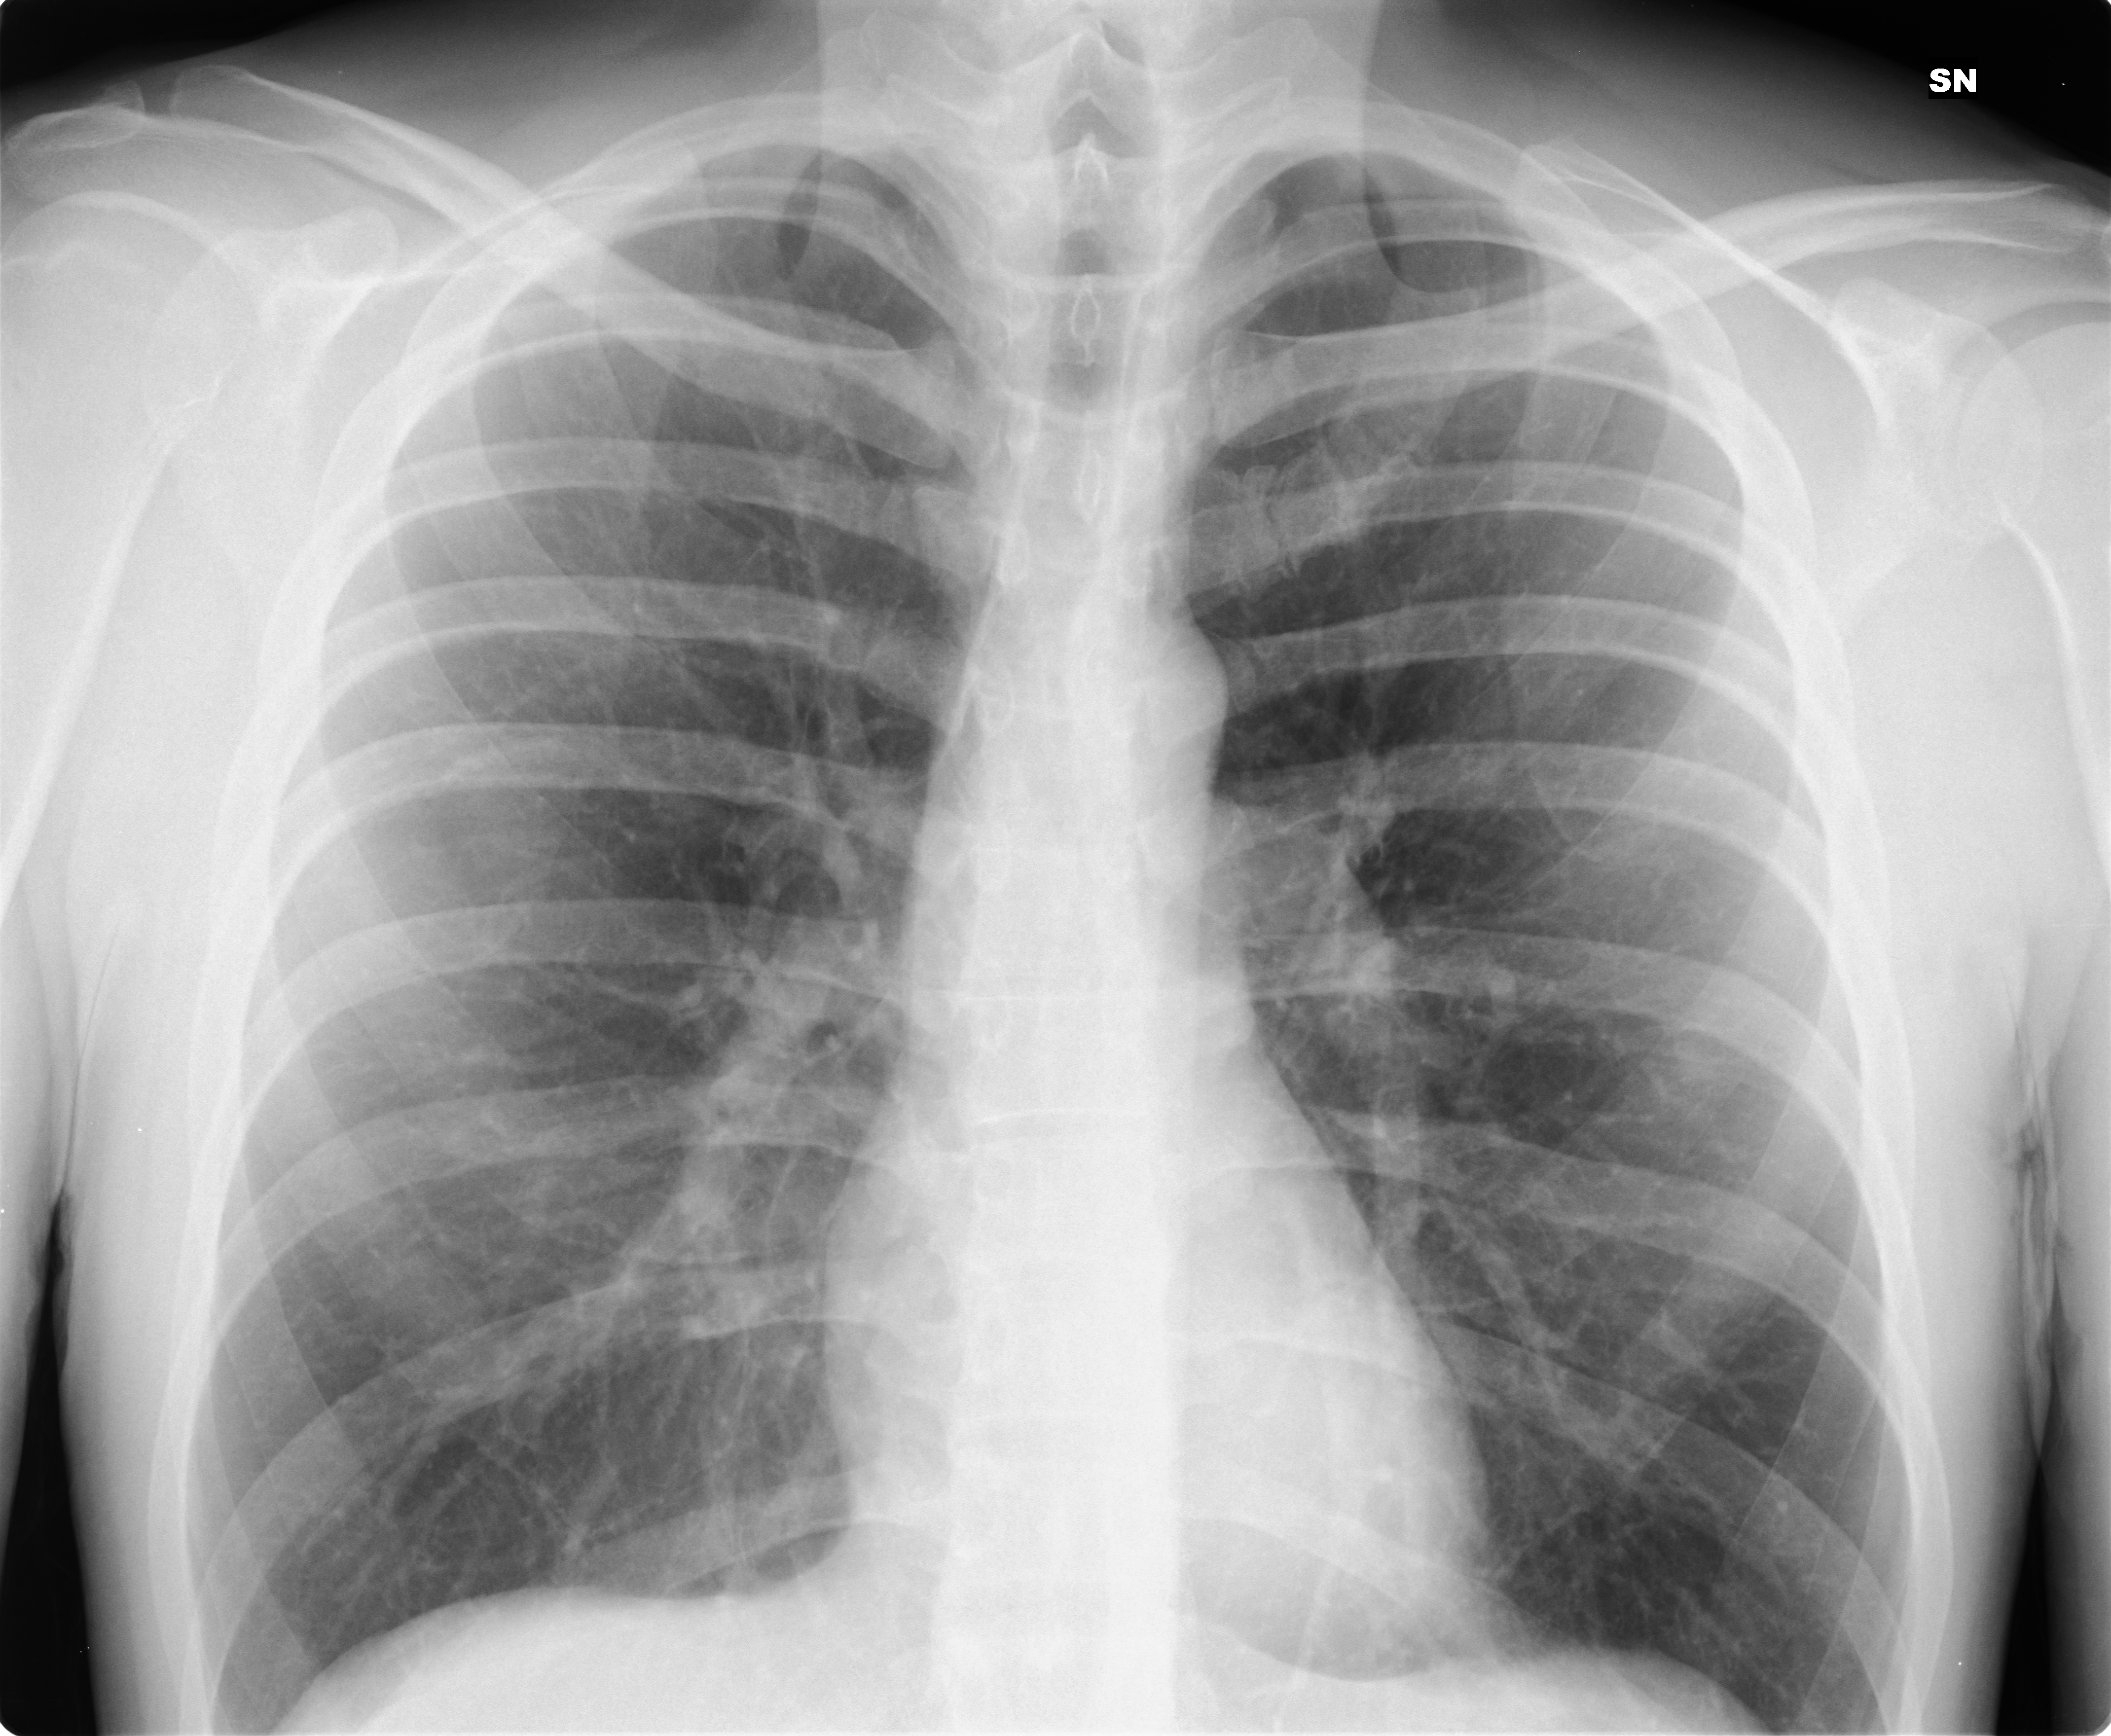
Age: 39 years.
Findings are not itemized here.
Study: CXR
Patient sex: male
Radiologists' label: no apparent lung pathology
SARS-CoV-2 swab result: positive